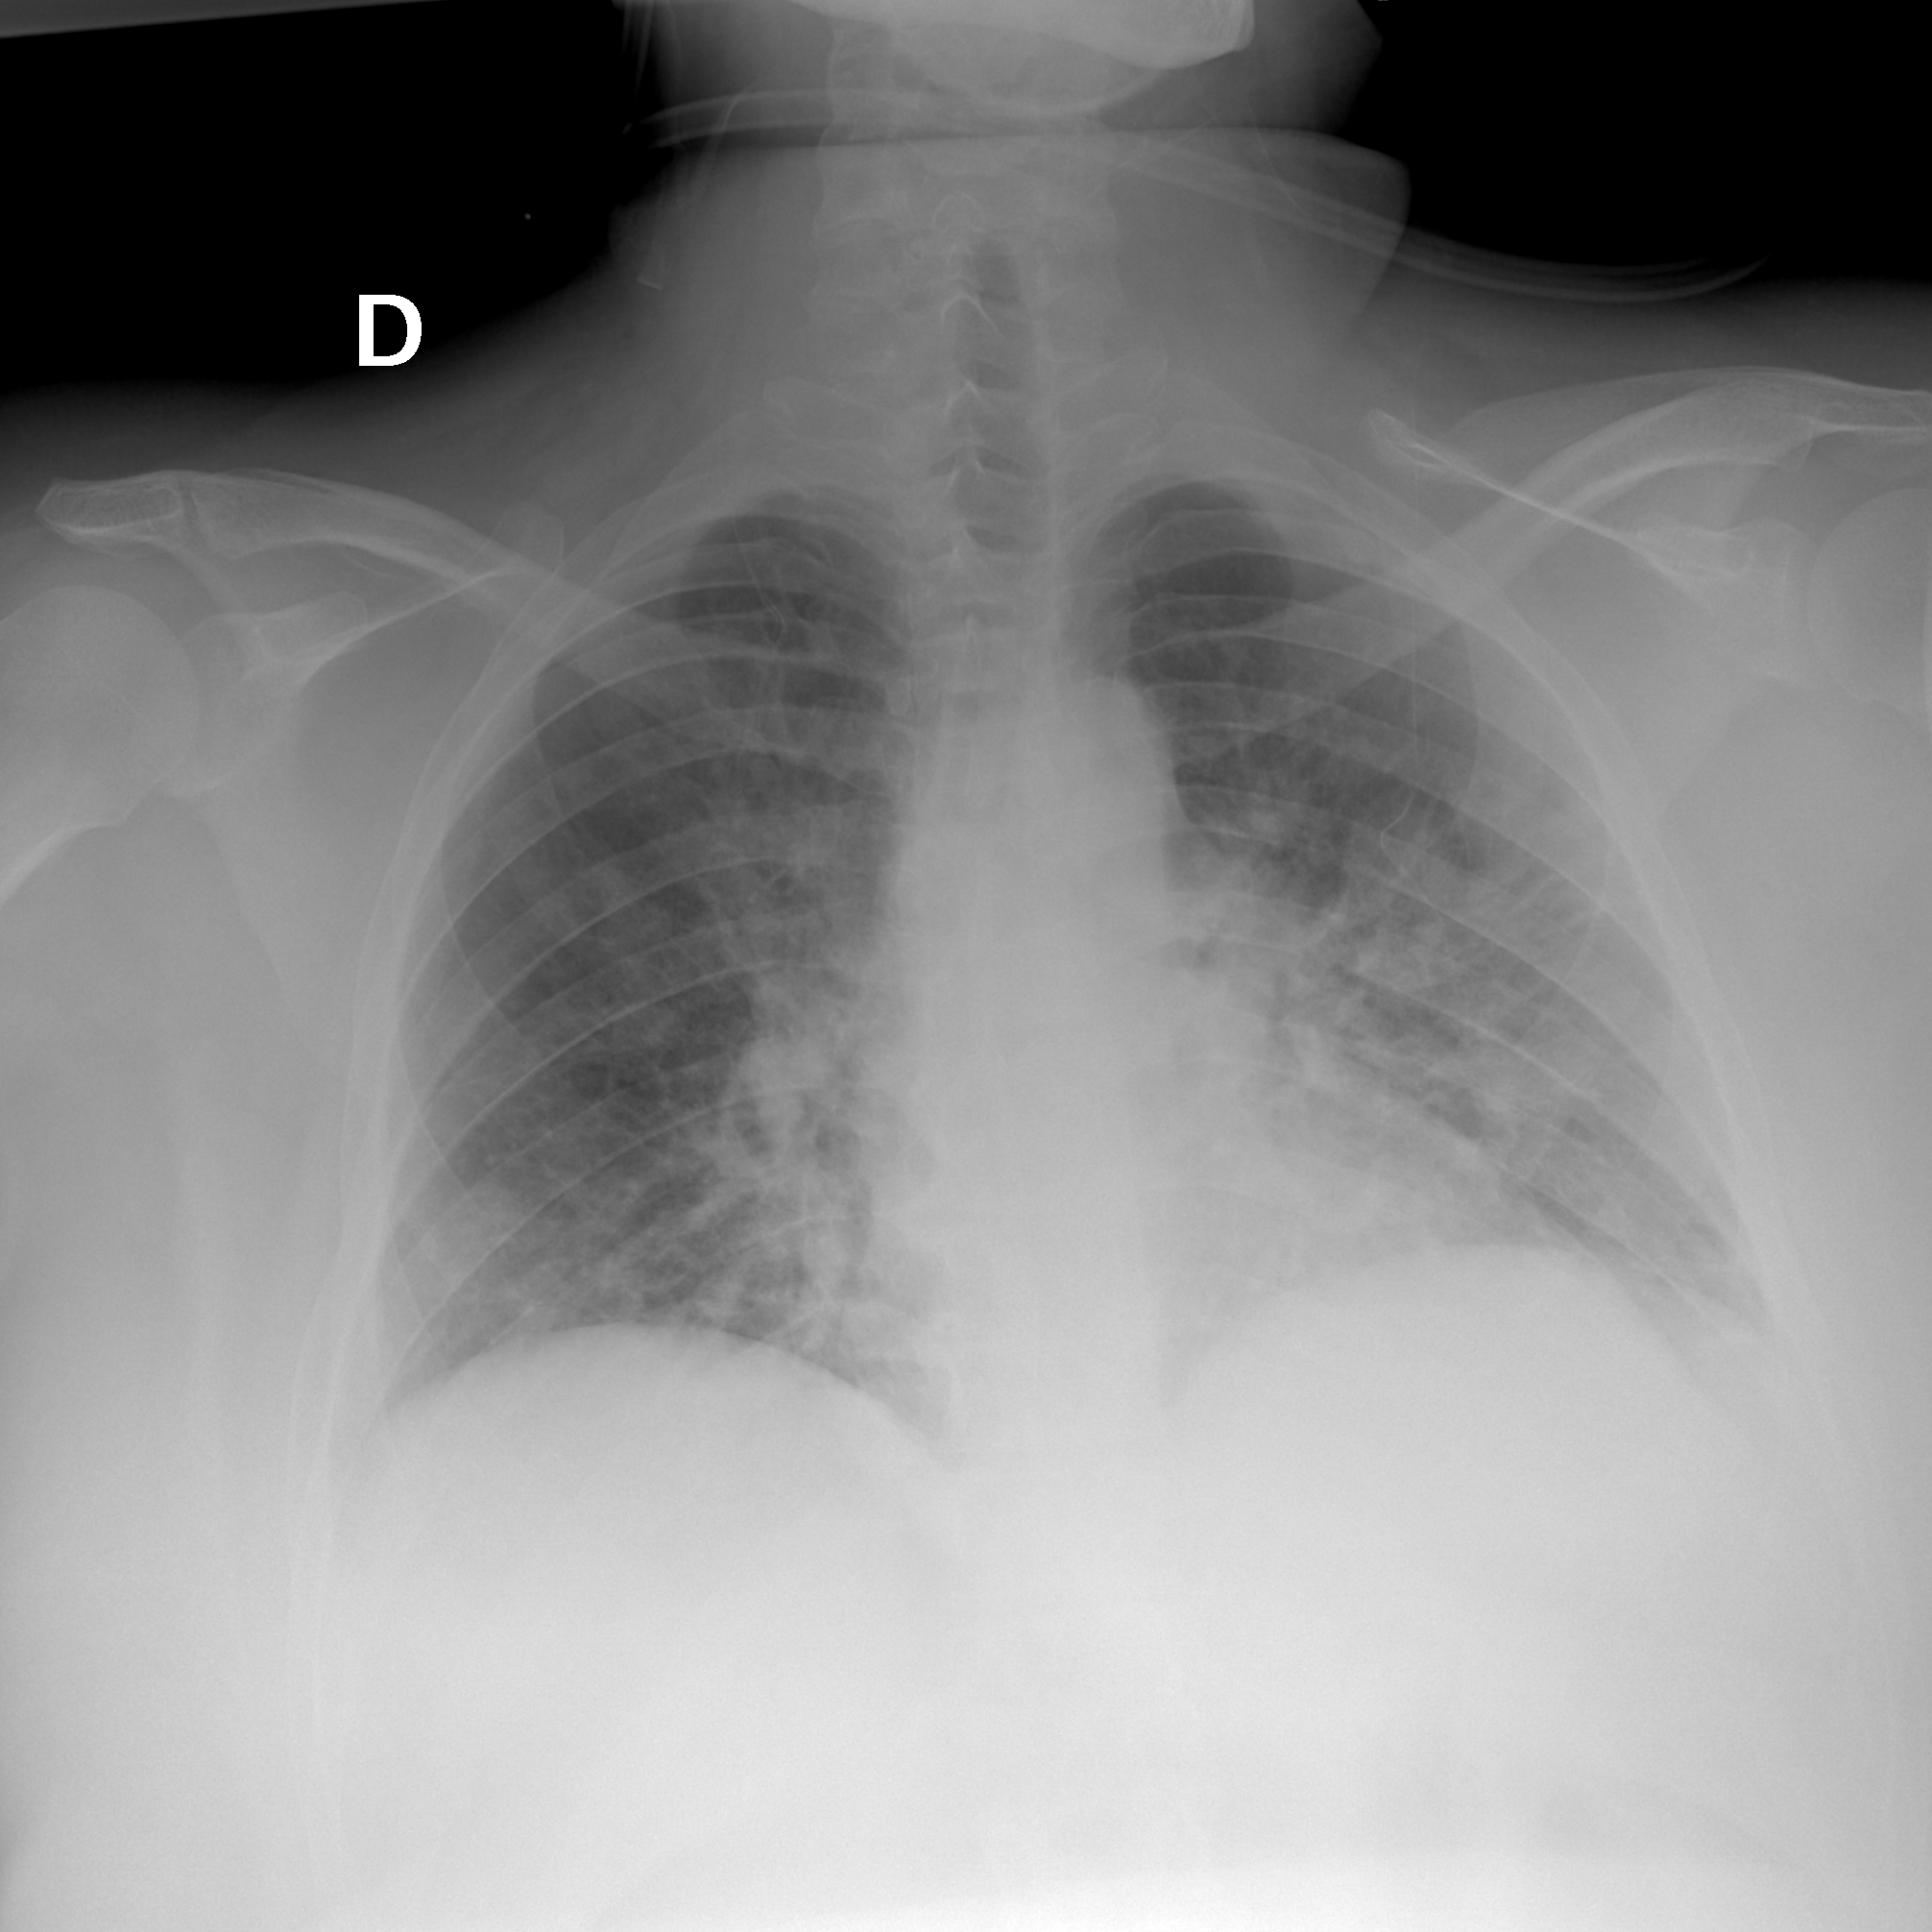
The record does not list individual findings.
CXR, AP (anteroposterior).
The nasopharyngeal swab was positive for SARS-CoV-2.